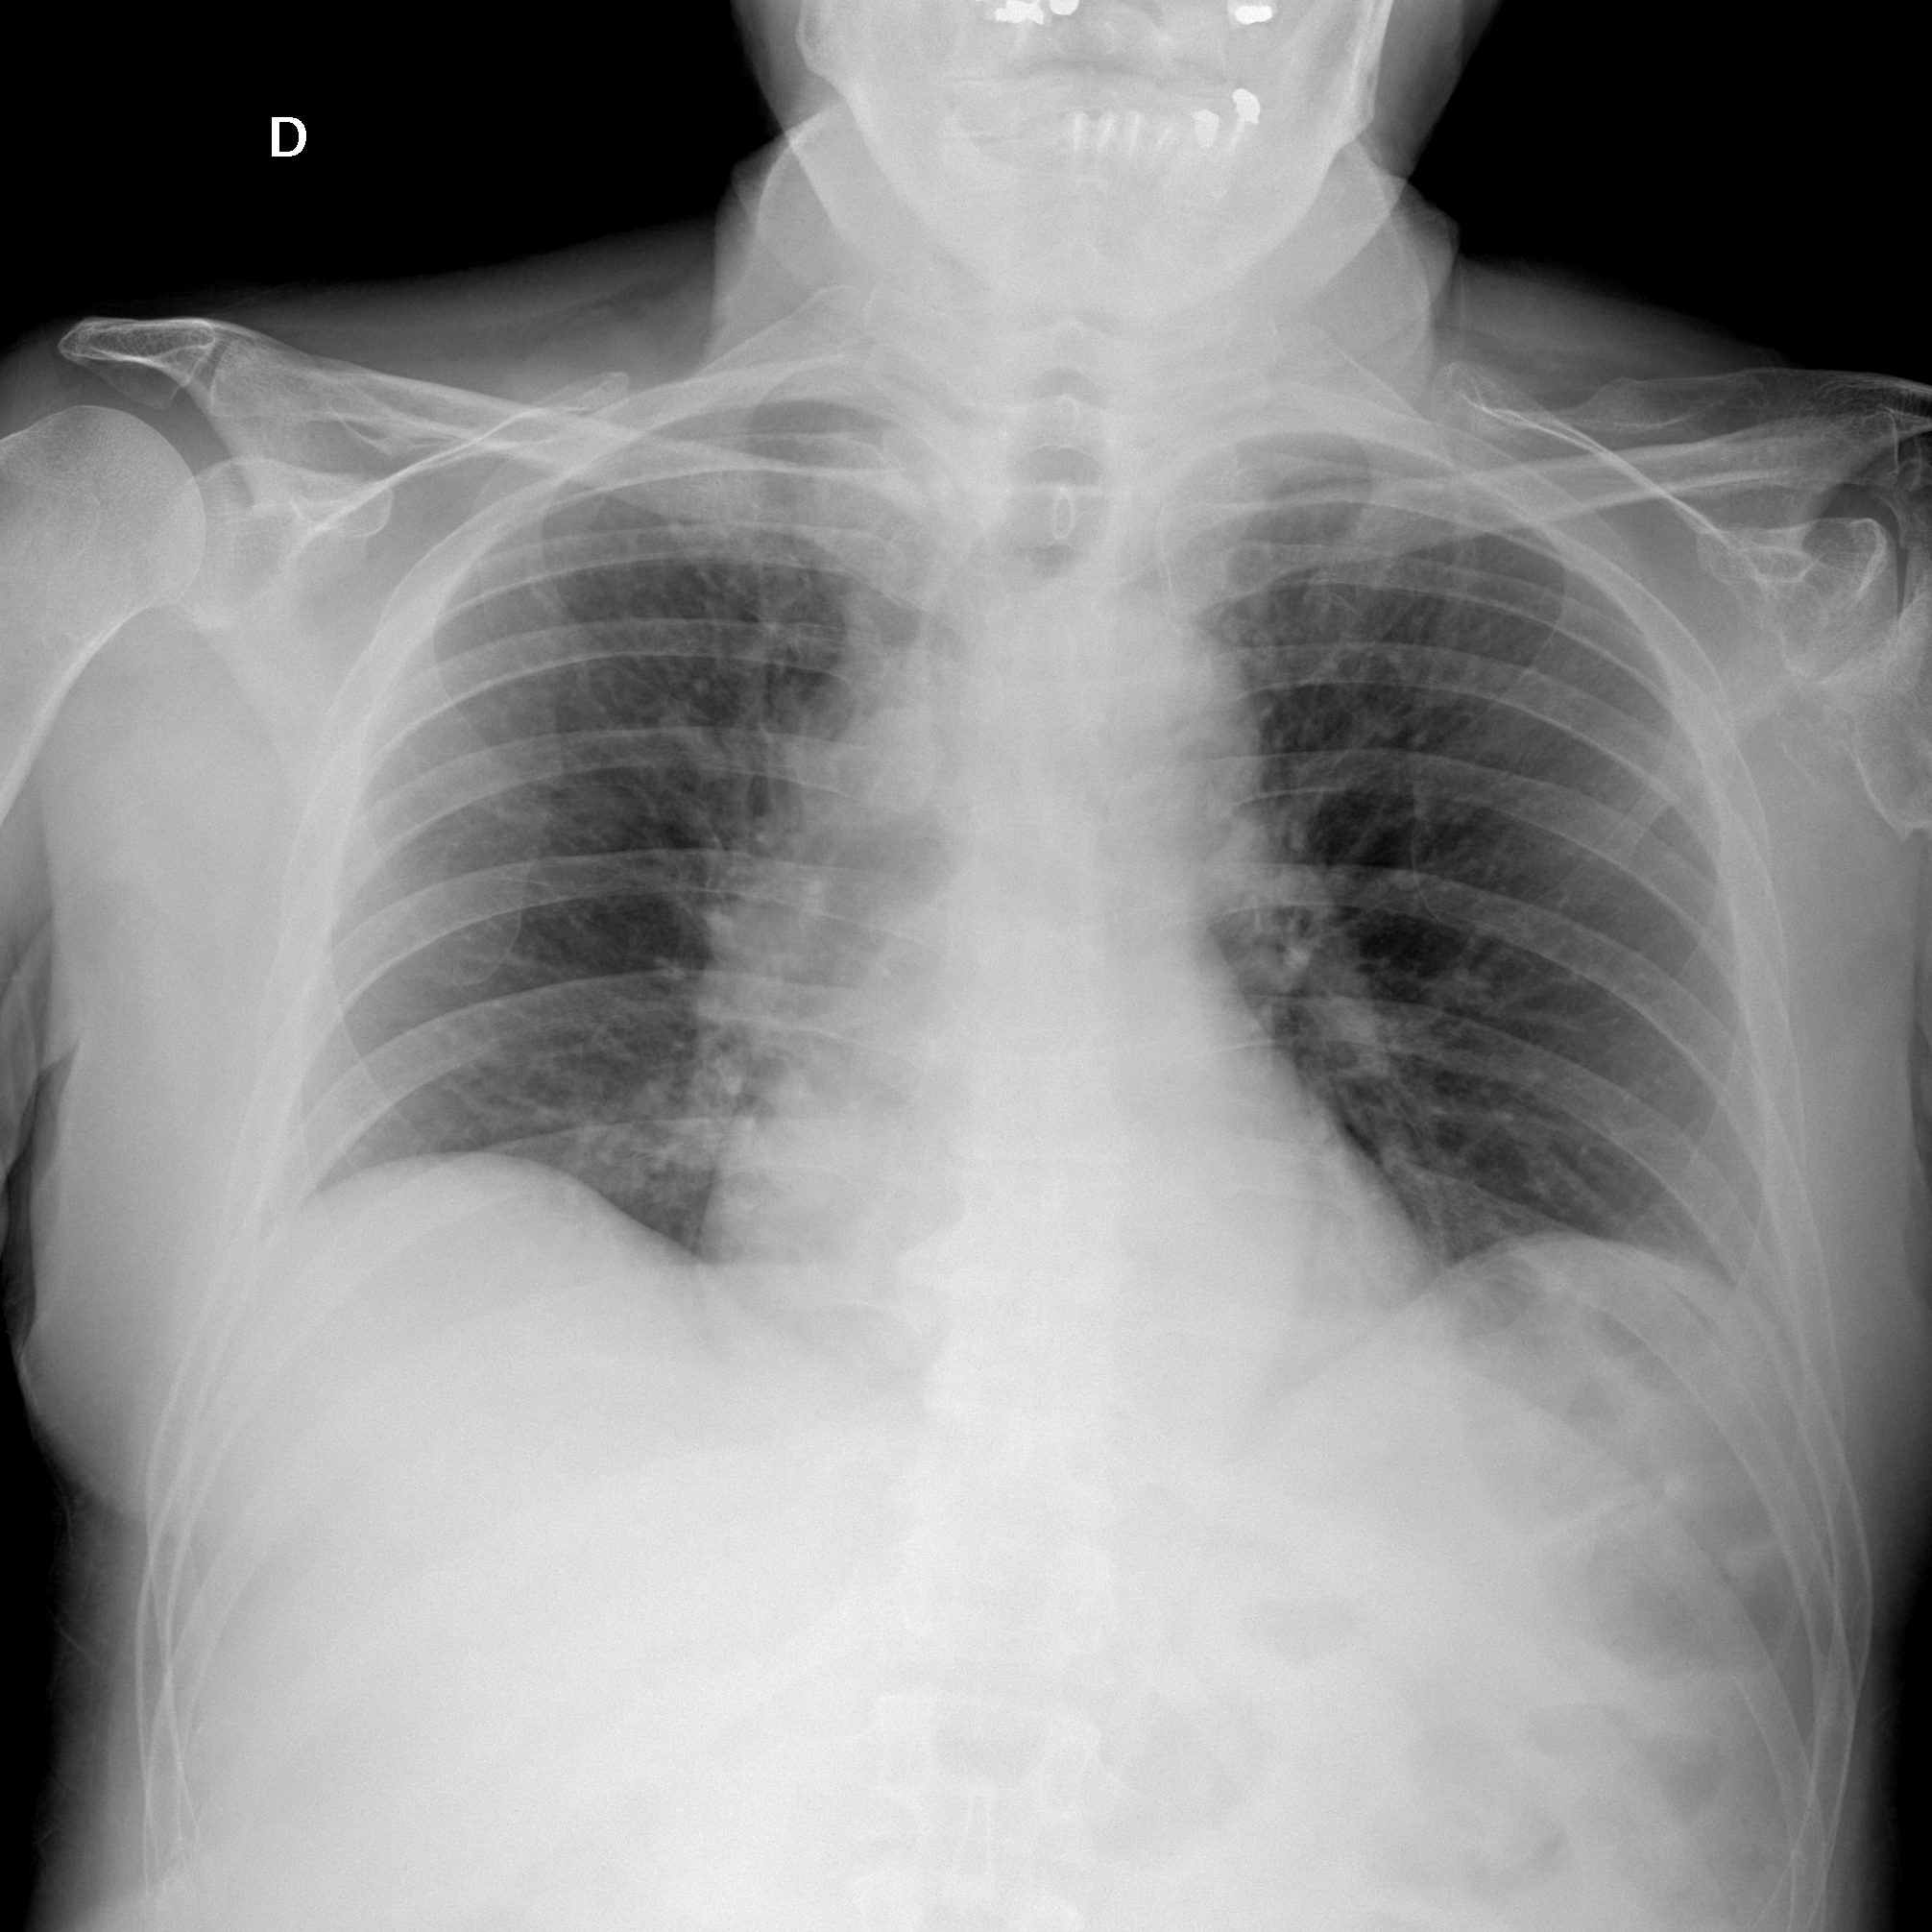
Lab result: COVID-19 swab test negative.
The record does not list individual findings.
Plain film of the chest, AP view.
According to the record, there is no apparent lung pathology.